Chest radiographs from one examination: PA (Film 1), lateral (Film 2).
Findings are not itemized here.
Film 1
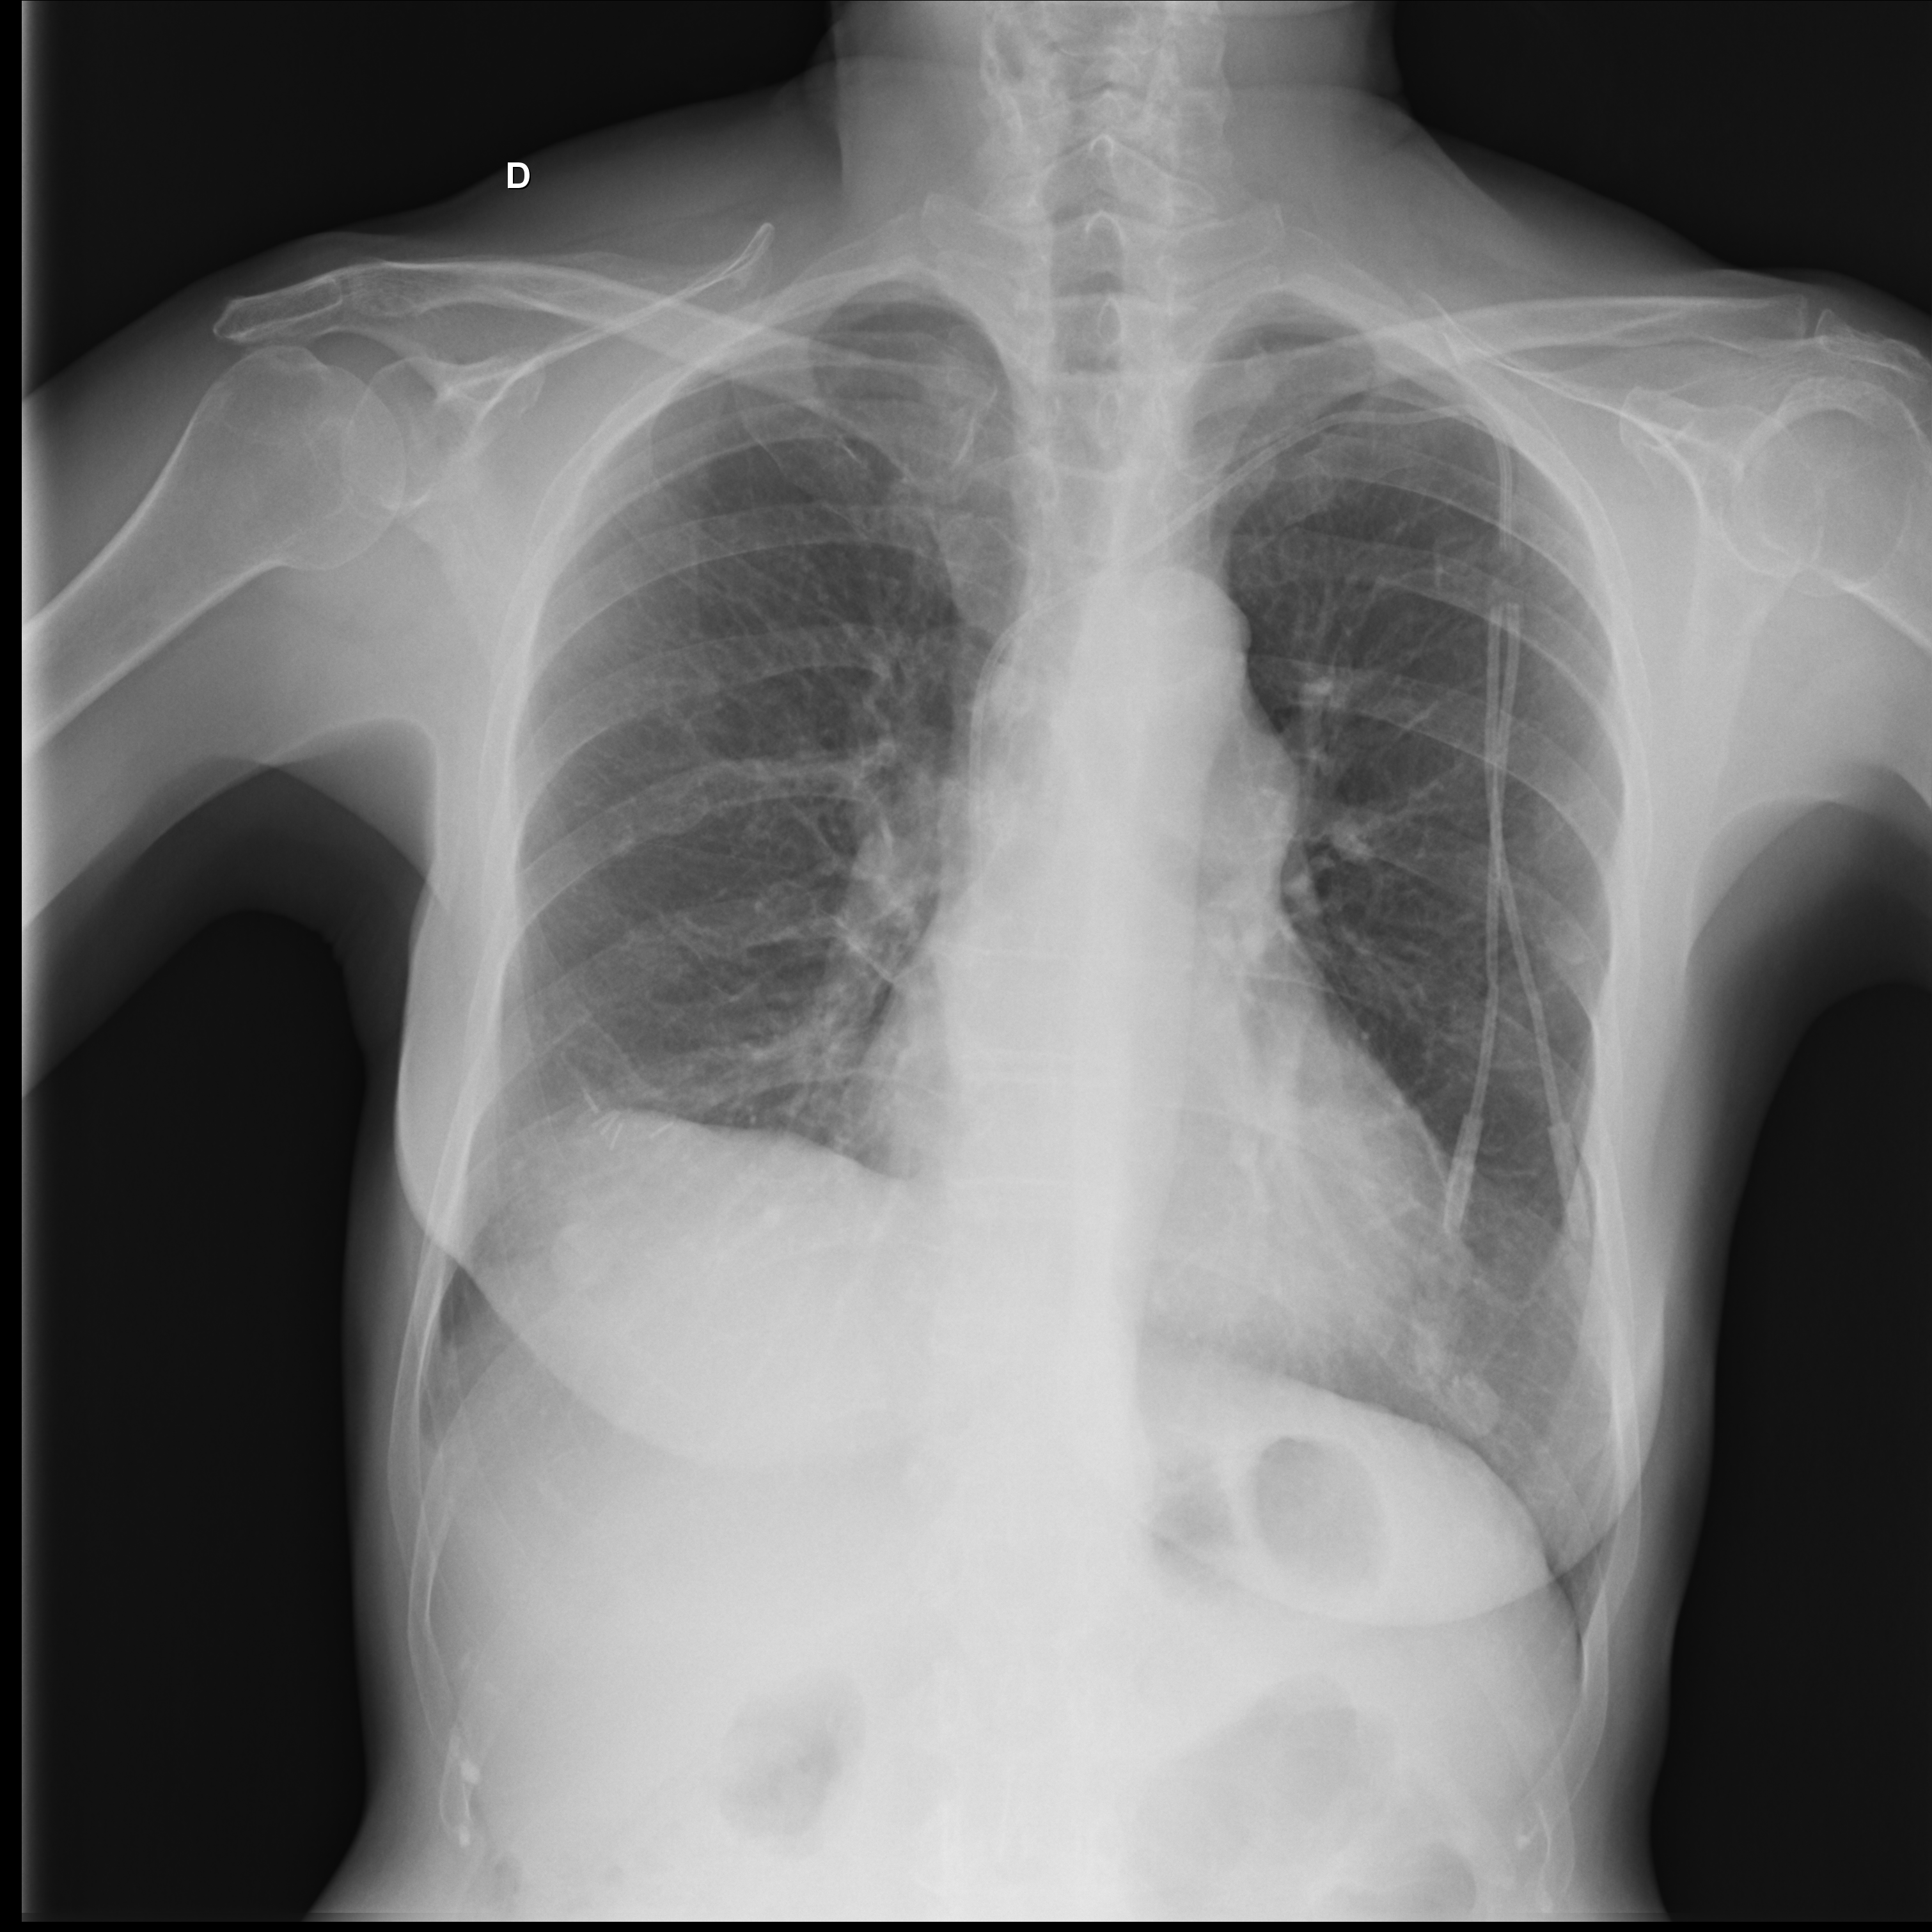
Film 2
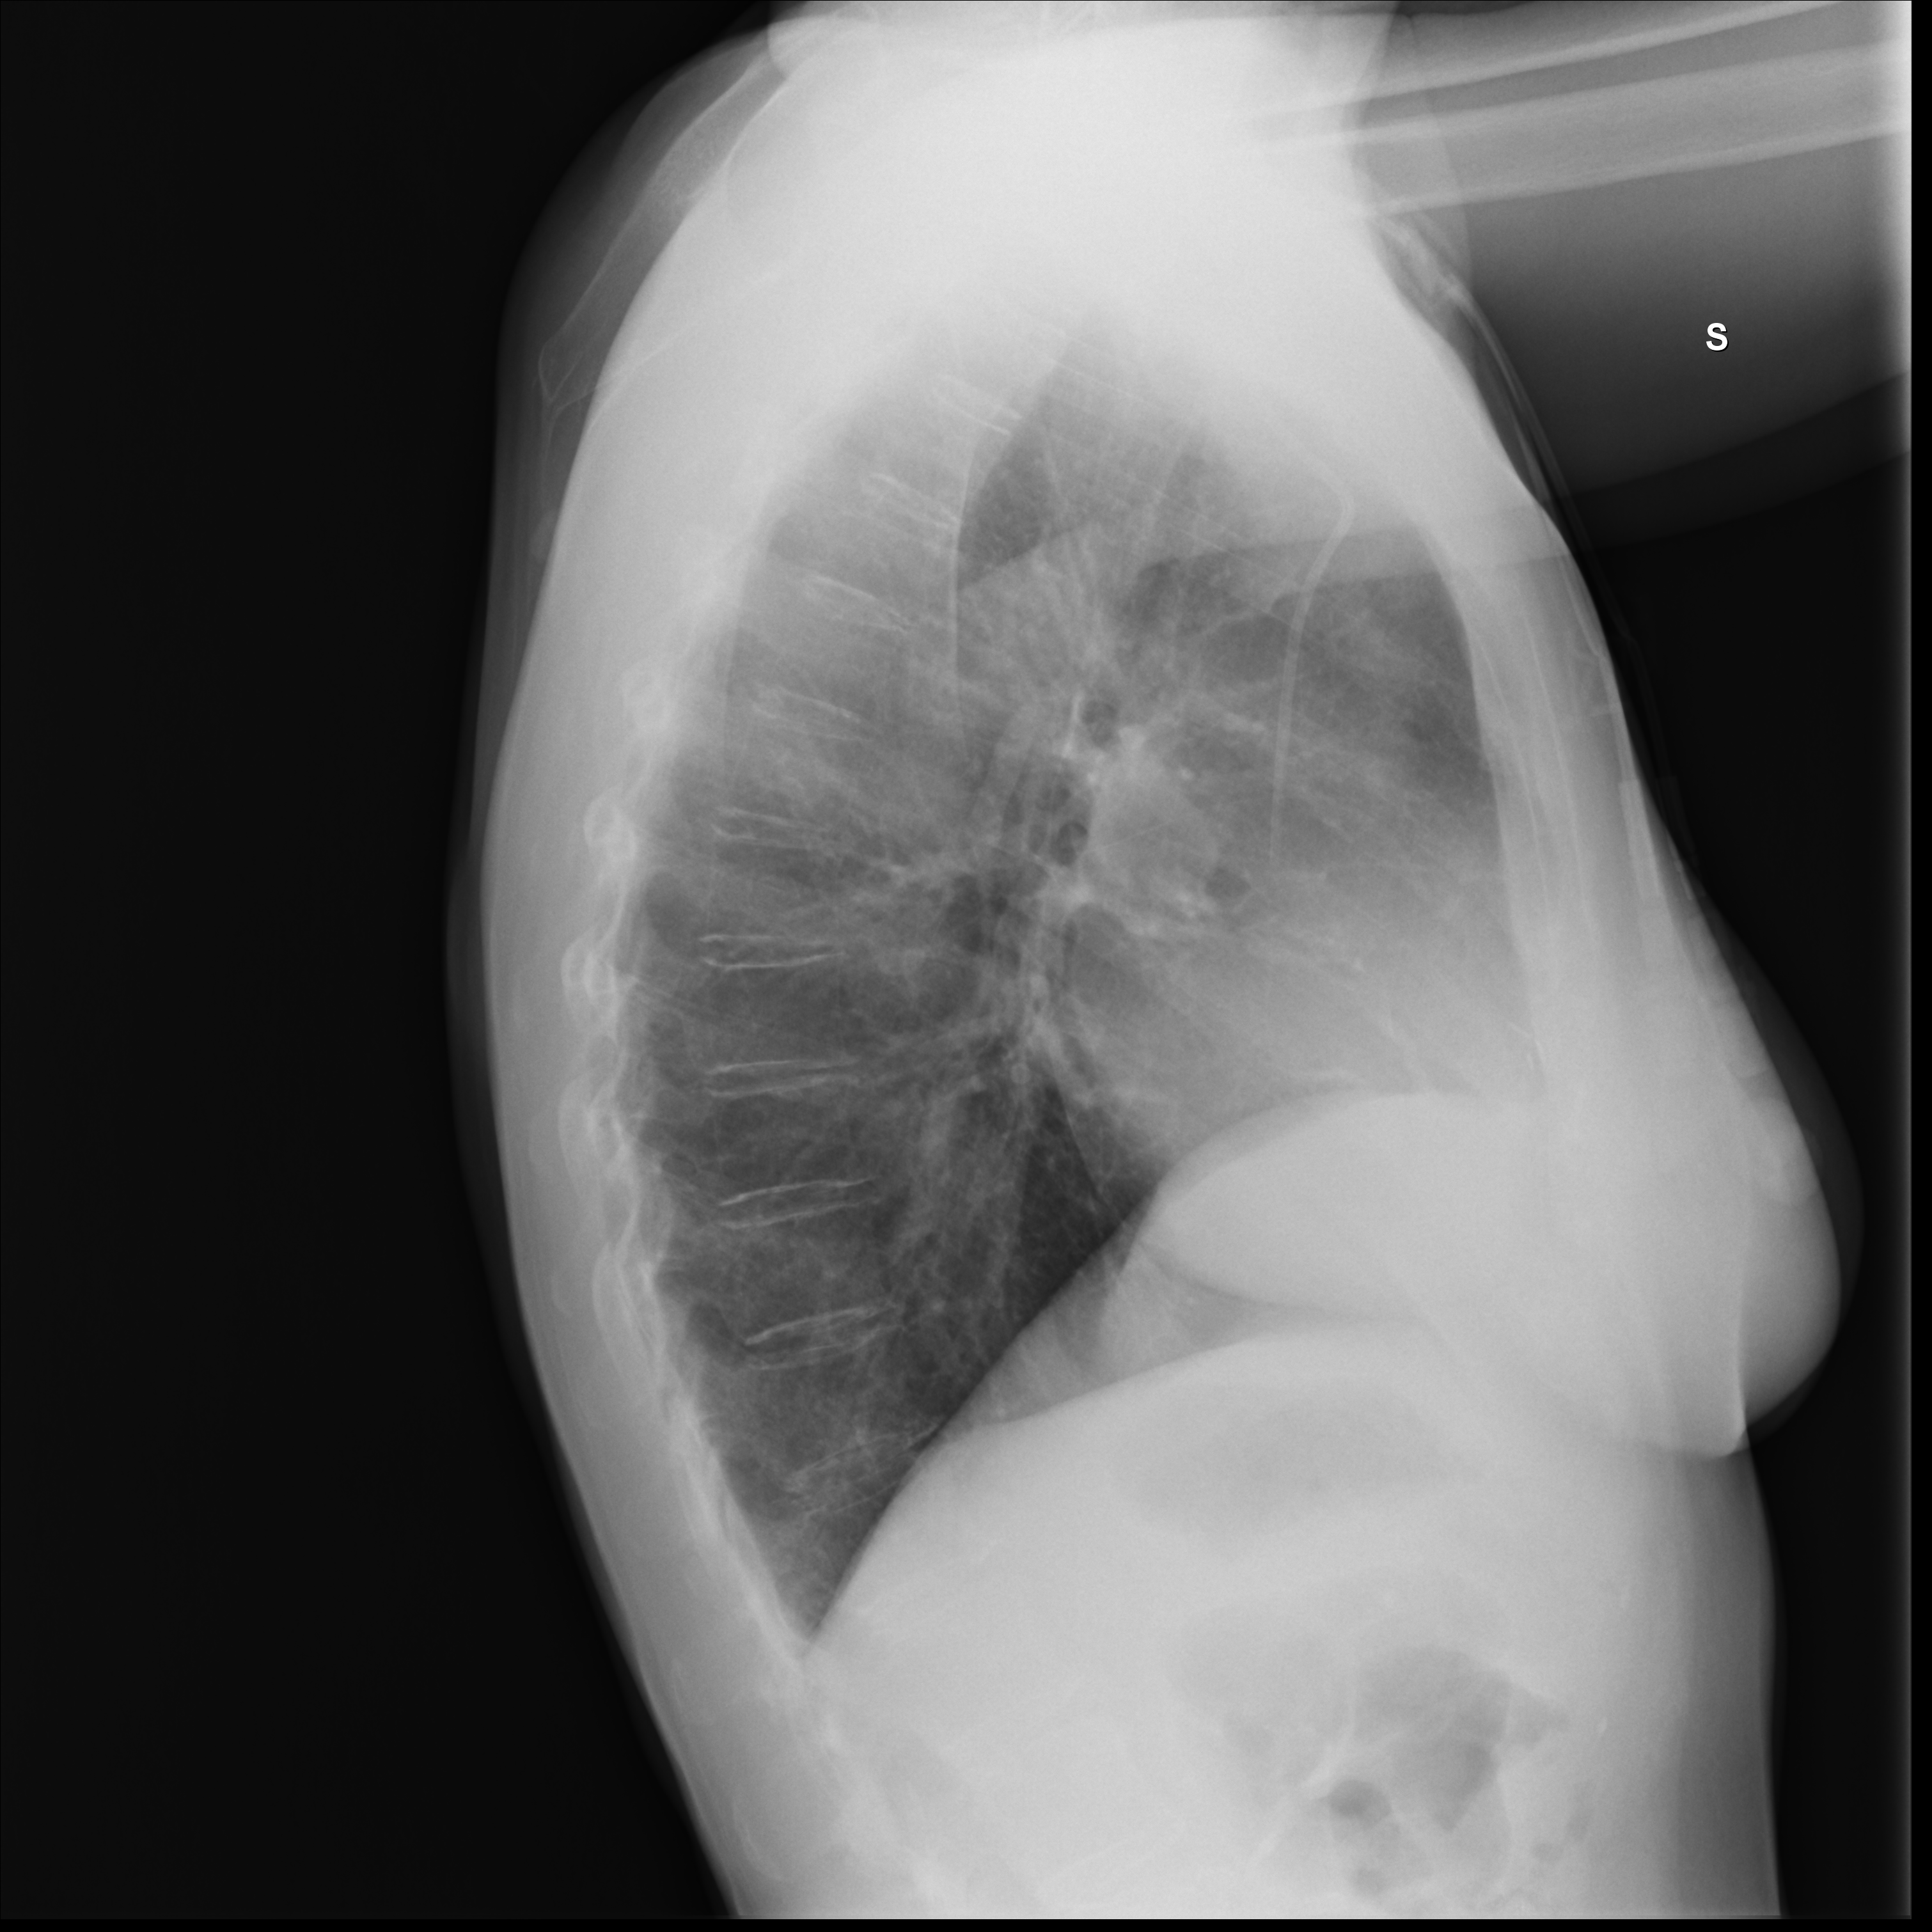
The patient's COVID-19 swab test came back negative.
At least one radiological finding was recorded.